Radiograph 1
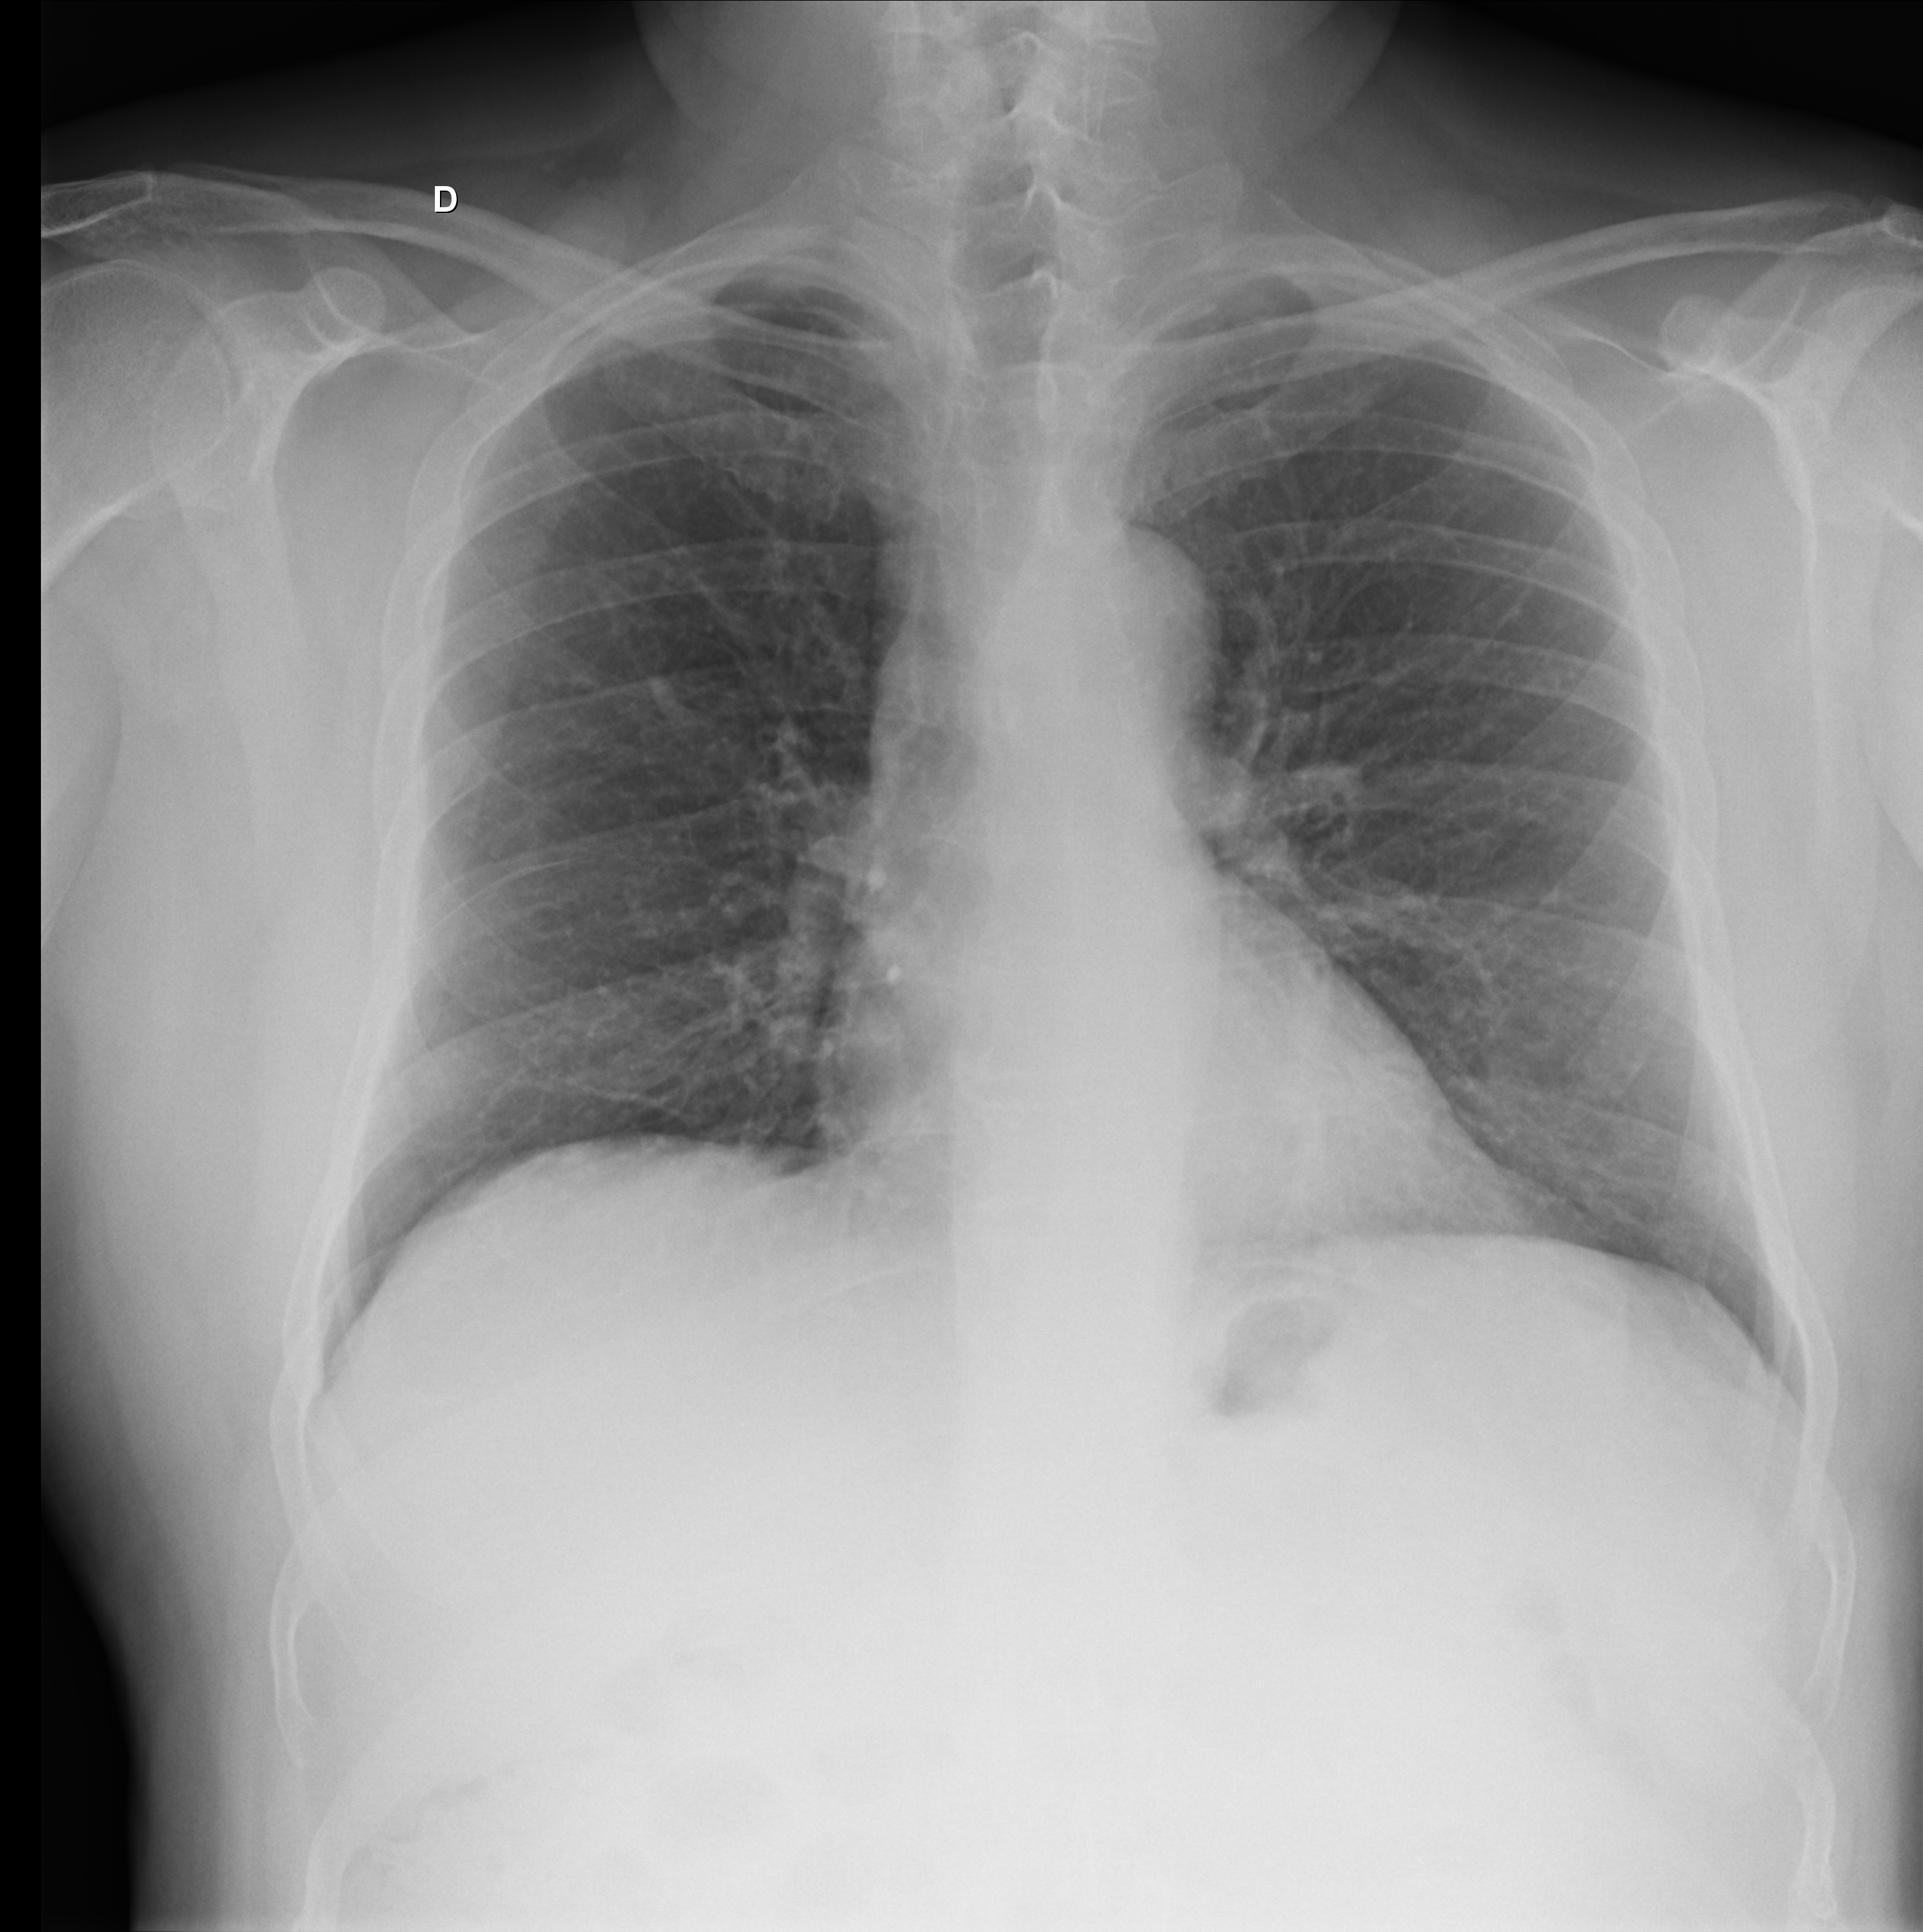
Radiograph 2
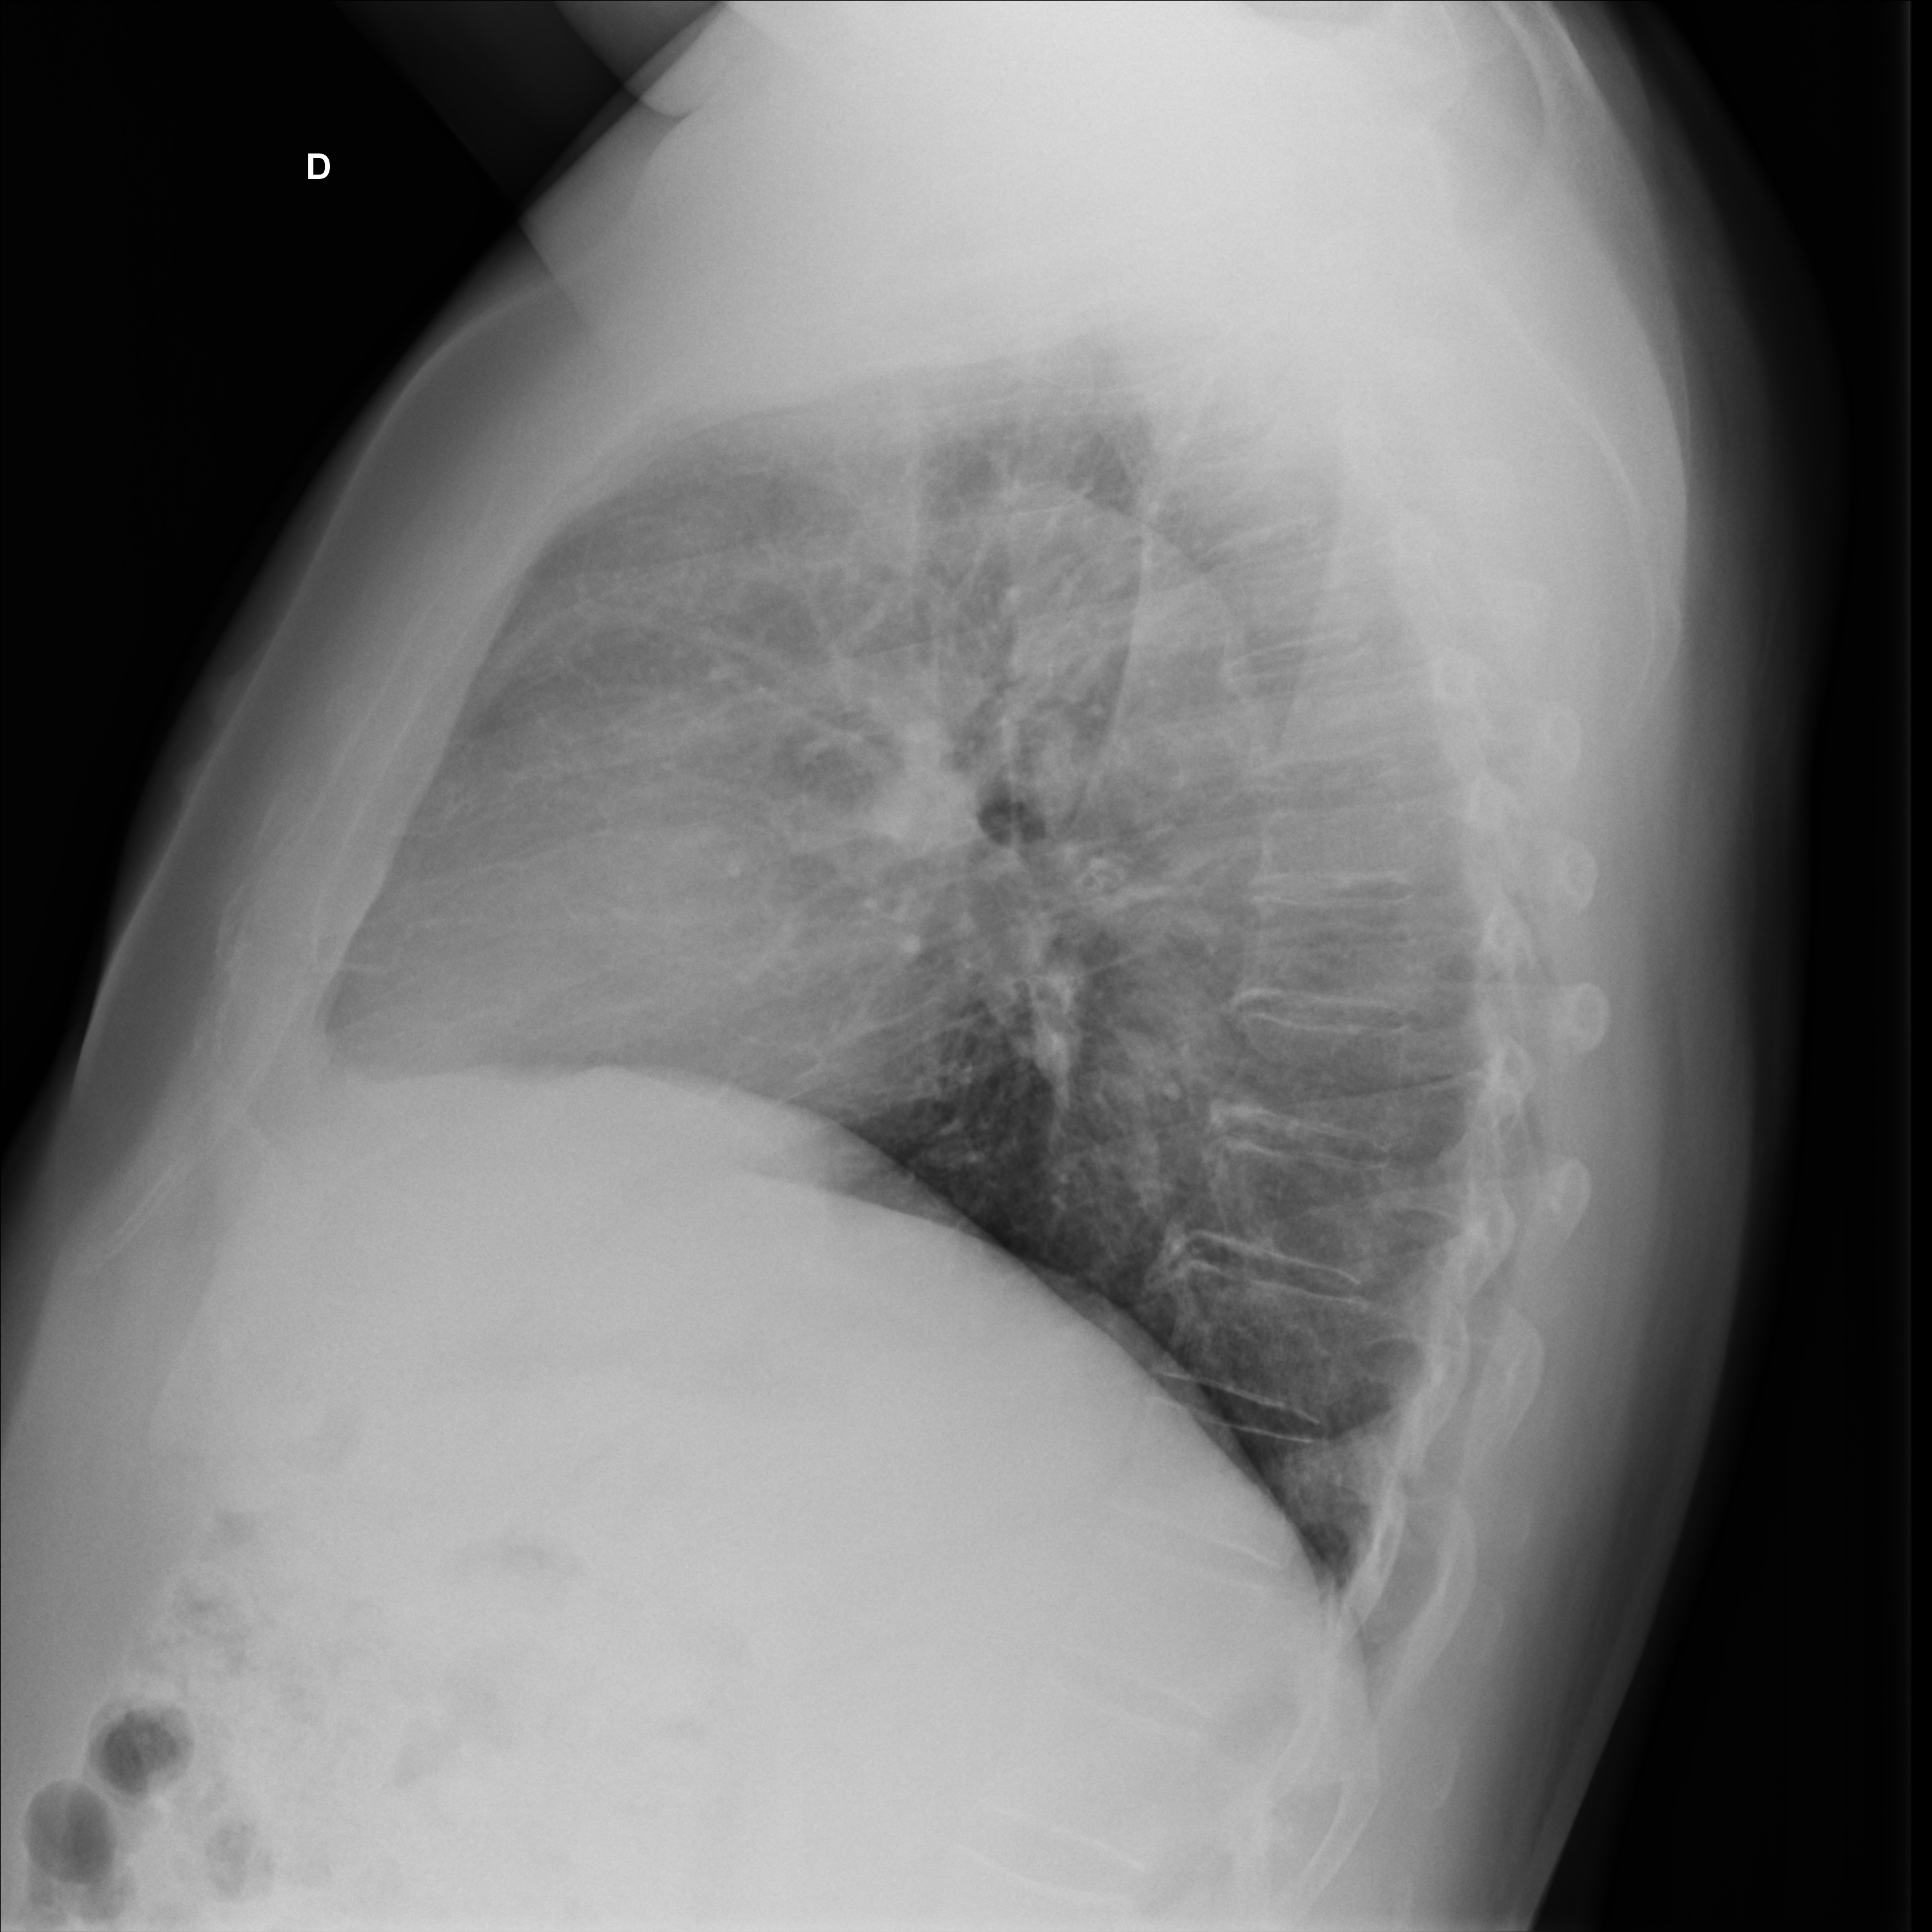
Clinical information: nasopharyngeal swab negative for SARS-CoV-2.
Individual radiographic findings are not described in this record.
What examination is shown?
Examination: chest radiography. Views: PA (Radiograph 1), lateral (Radiograph 2).
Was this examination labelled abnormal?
No. The examination was classed as showing no apparent lung pathology.